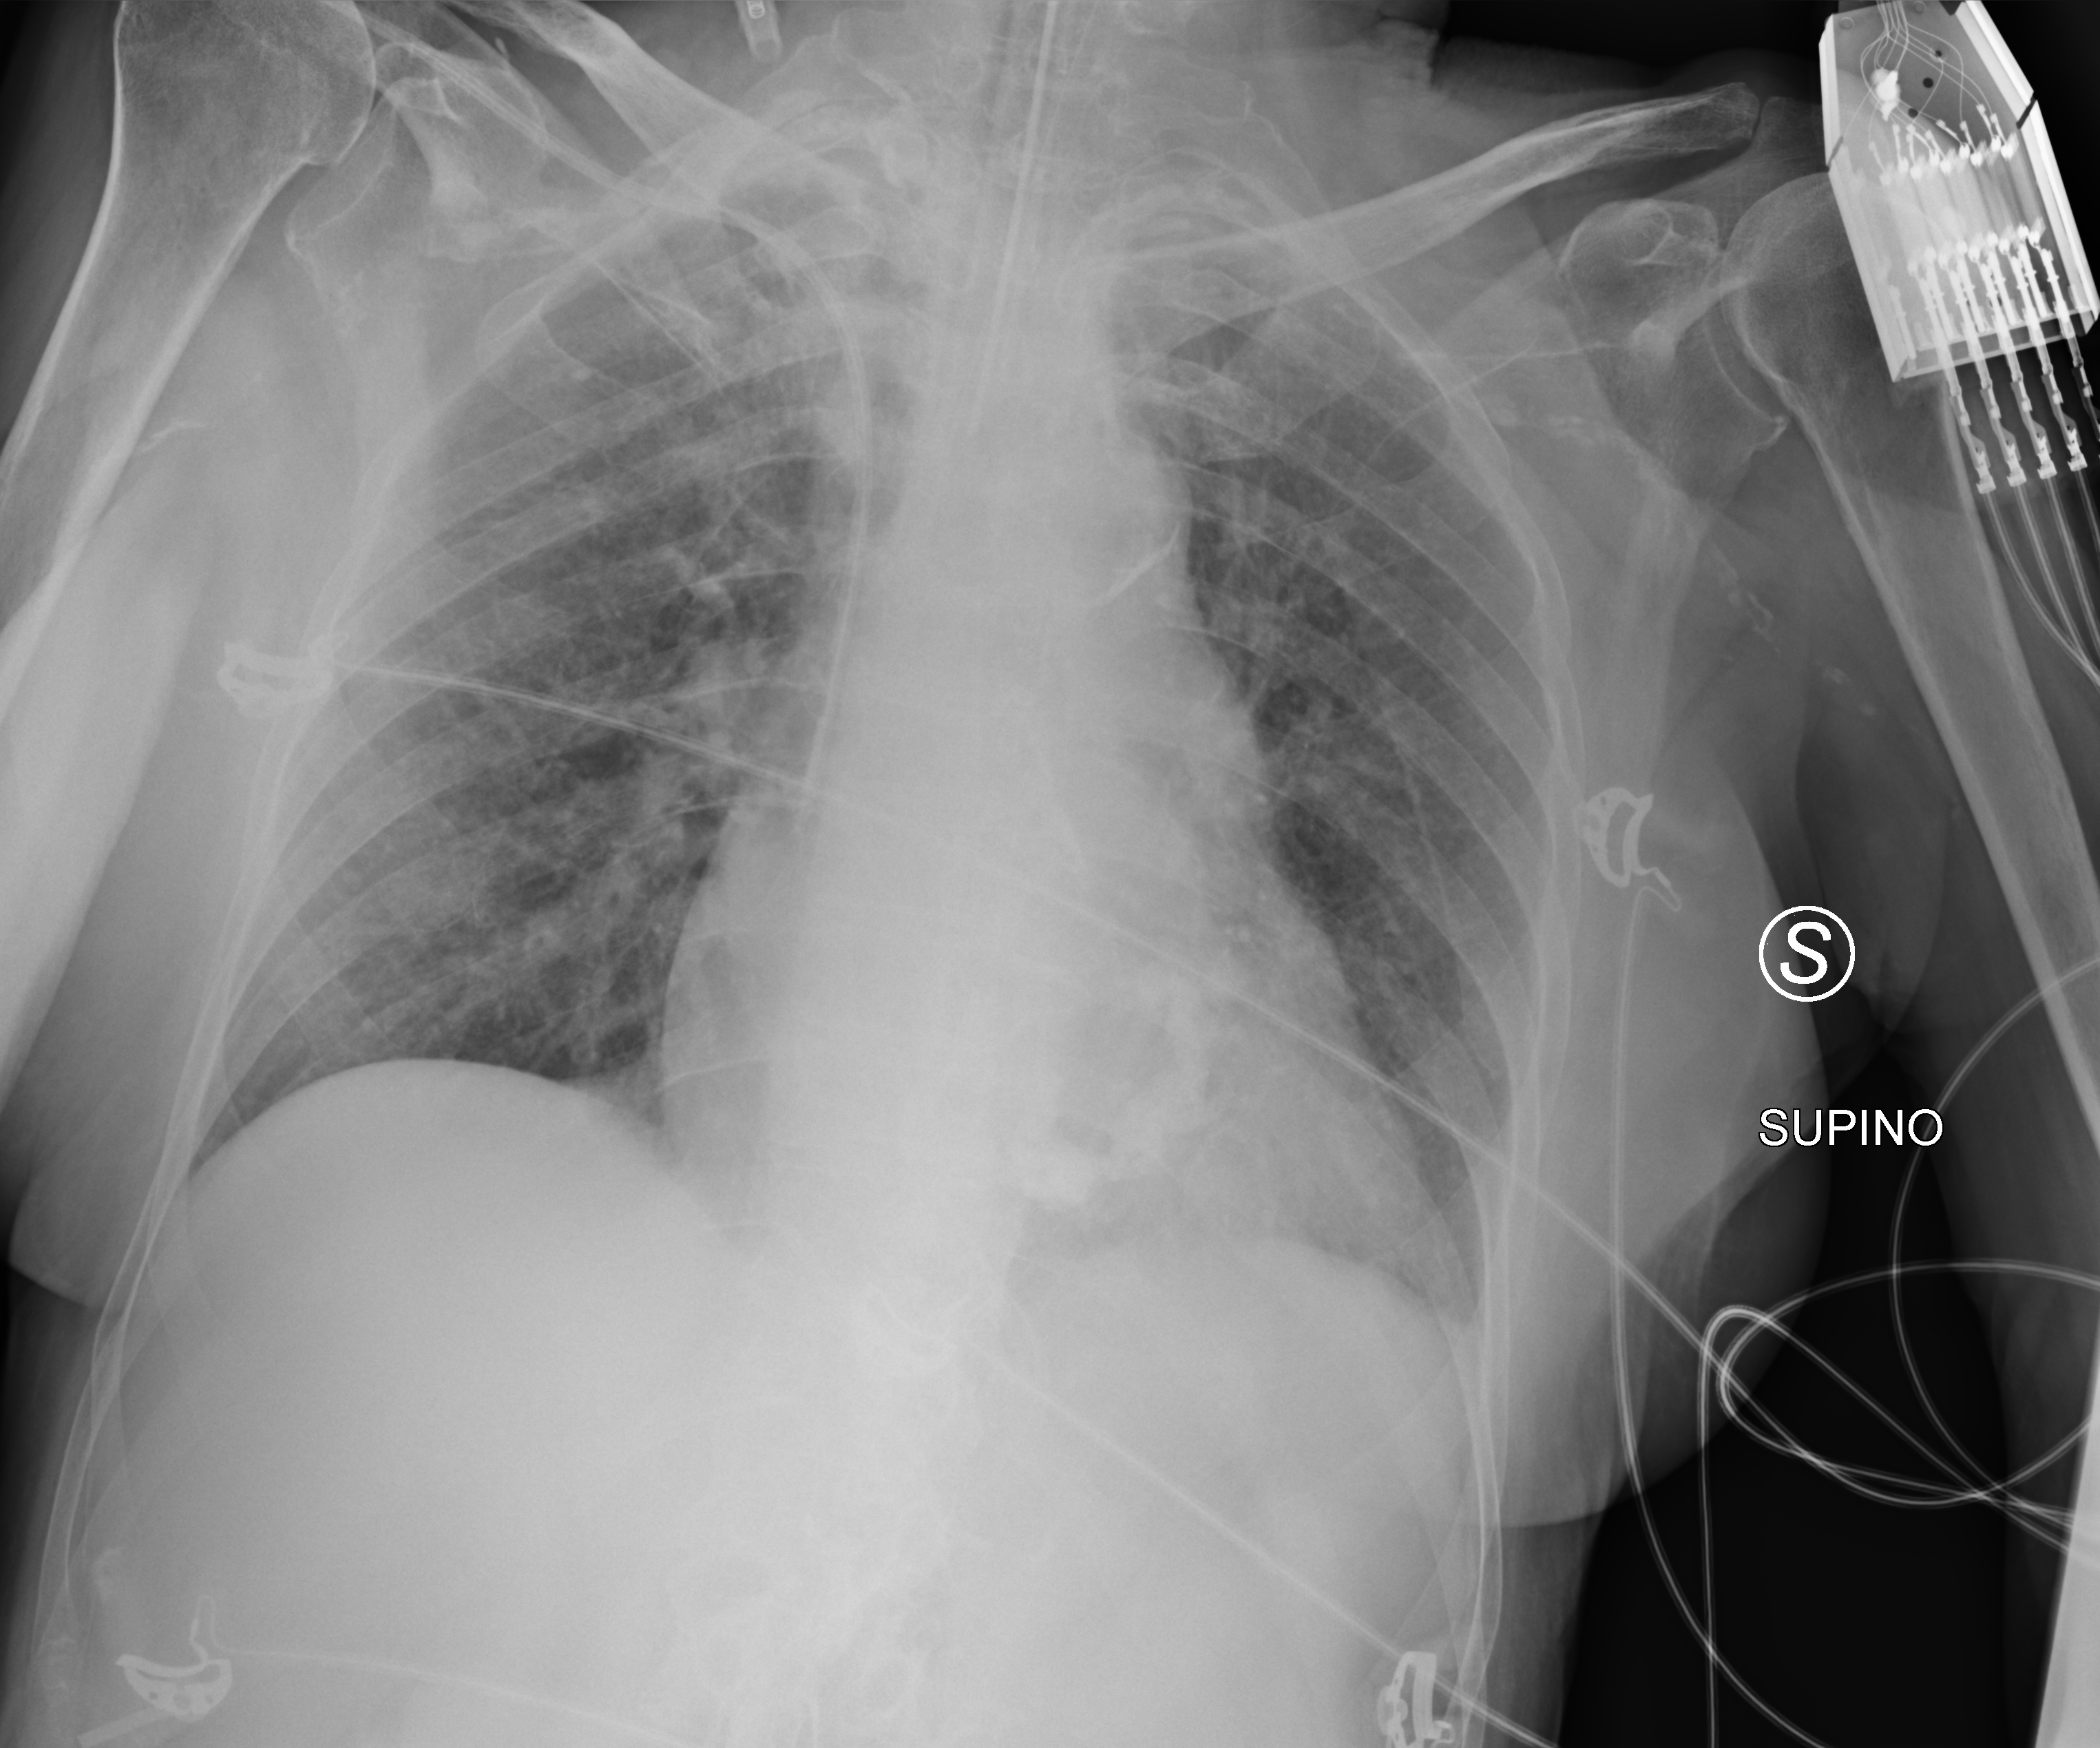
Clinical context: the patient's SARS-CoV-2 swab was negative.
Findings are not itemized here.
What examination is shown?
Chest radiograph, AP (anteroposterior) view.
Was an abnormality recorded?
Yes. A radiological abnormality was recorded.